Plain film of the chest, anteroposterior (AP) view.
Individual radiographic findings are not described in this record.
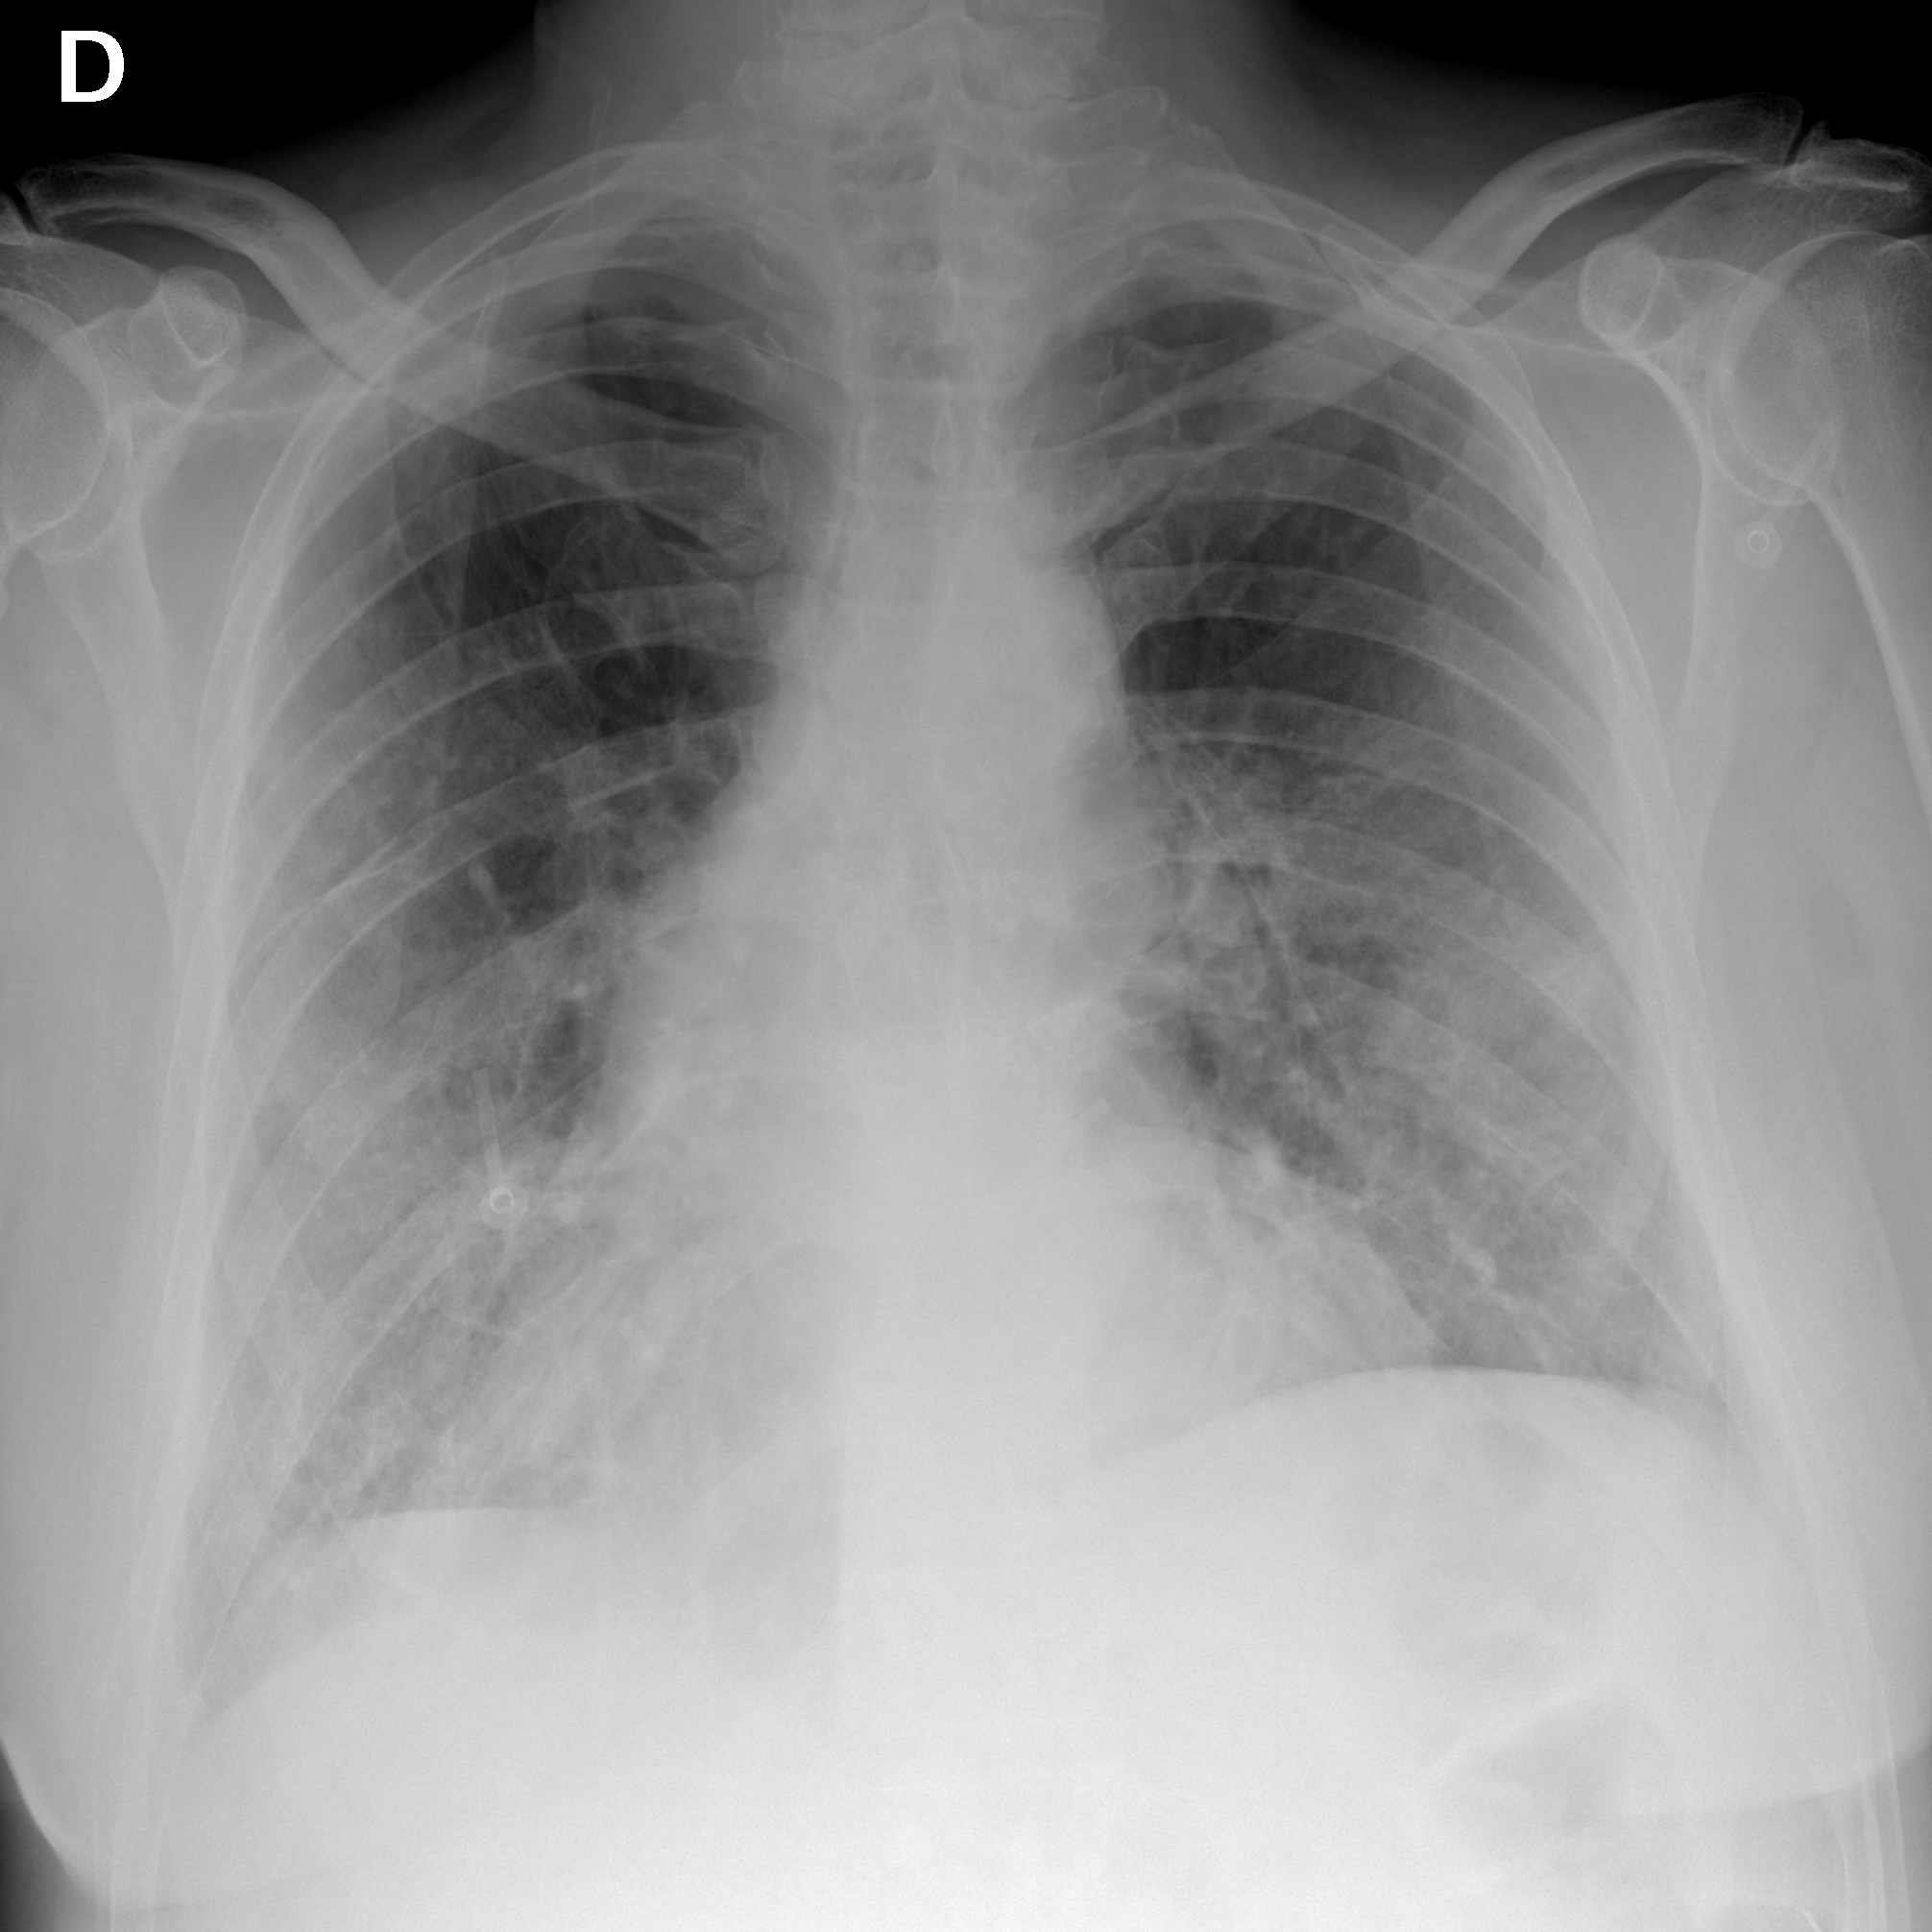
{
  "covid19_swab": "positive"
}